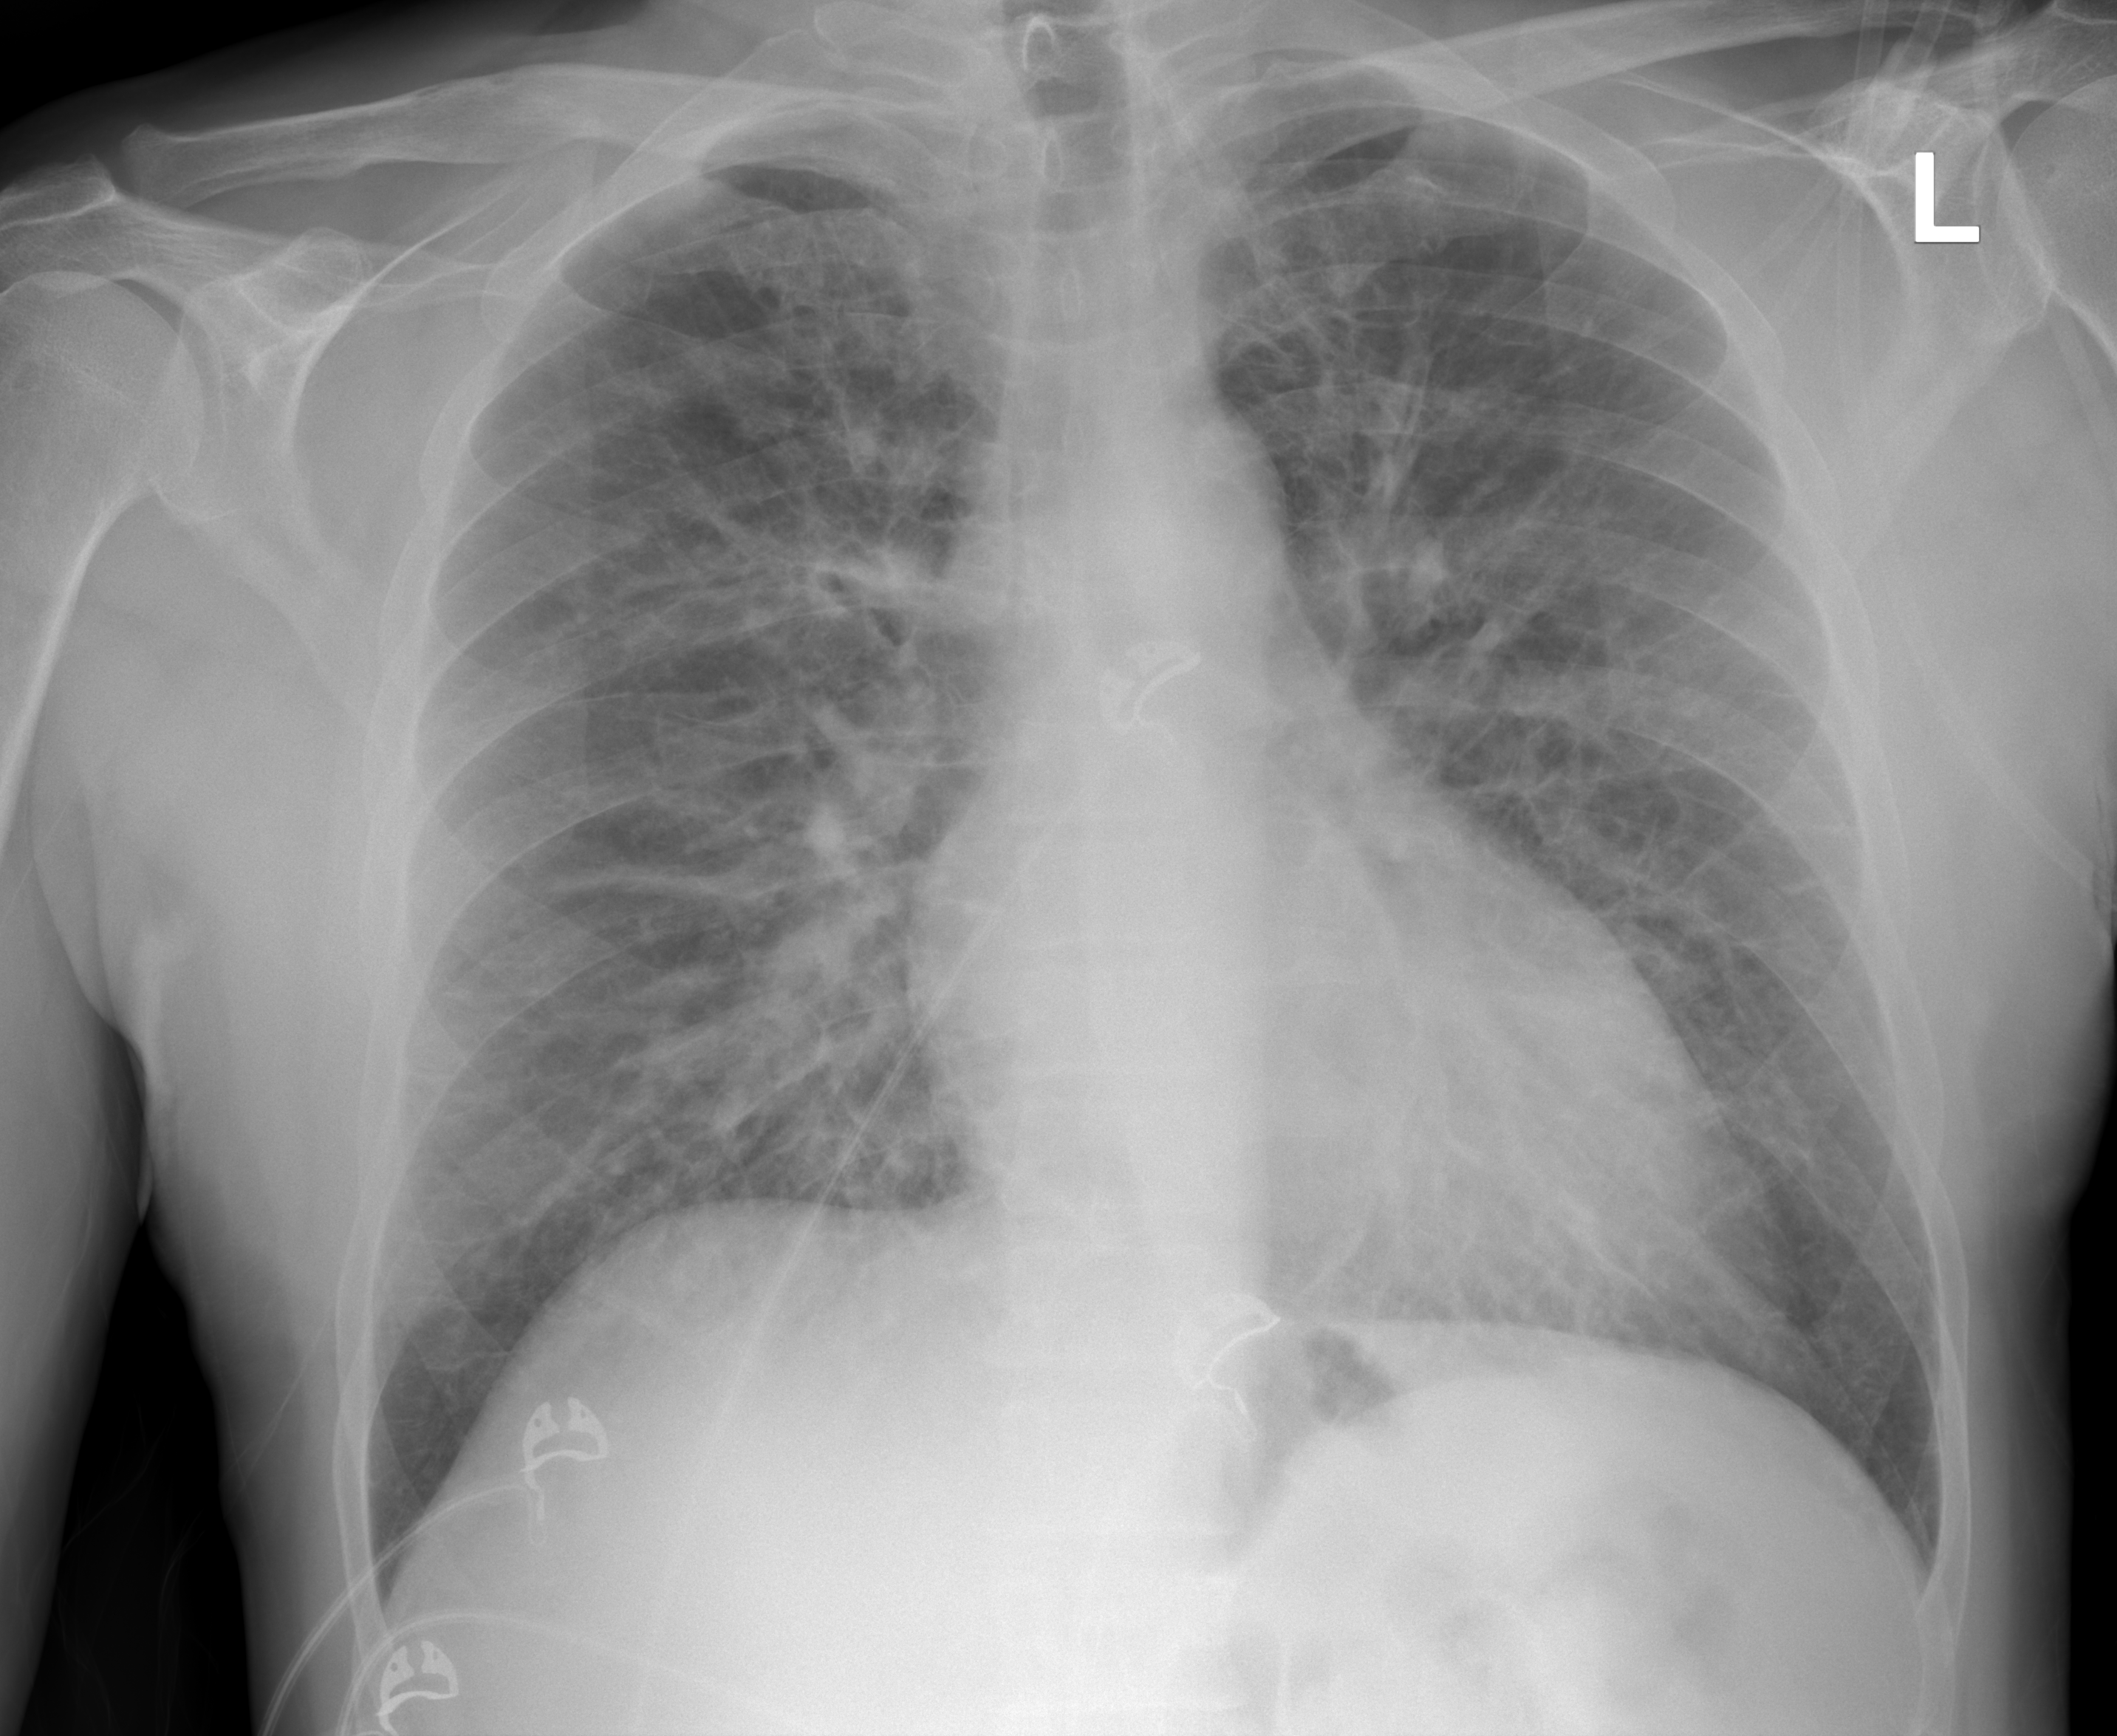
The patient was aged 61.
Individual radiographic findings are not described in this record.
{"study": "chest X-ray", "view": "anteroposterior (AP)", "patient_sex": "male", "sars_cov_2_swab": "positive", "finding_label": "no apparent lung abnormality"}